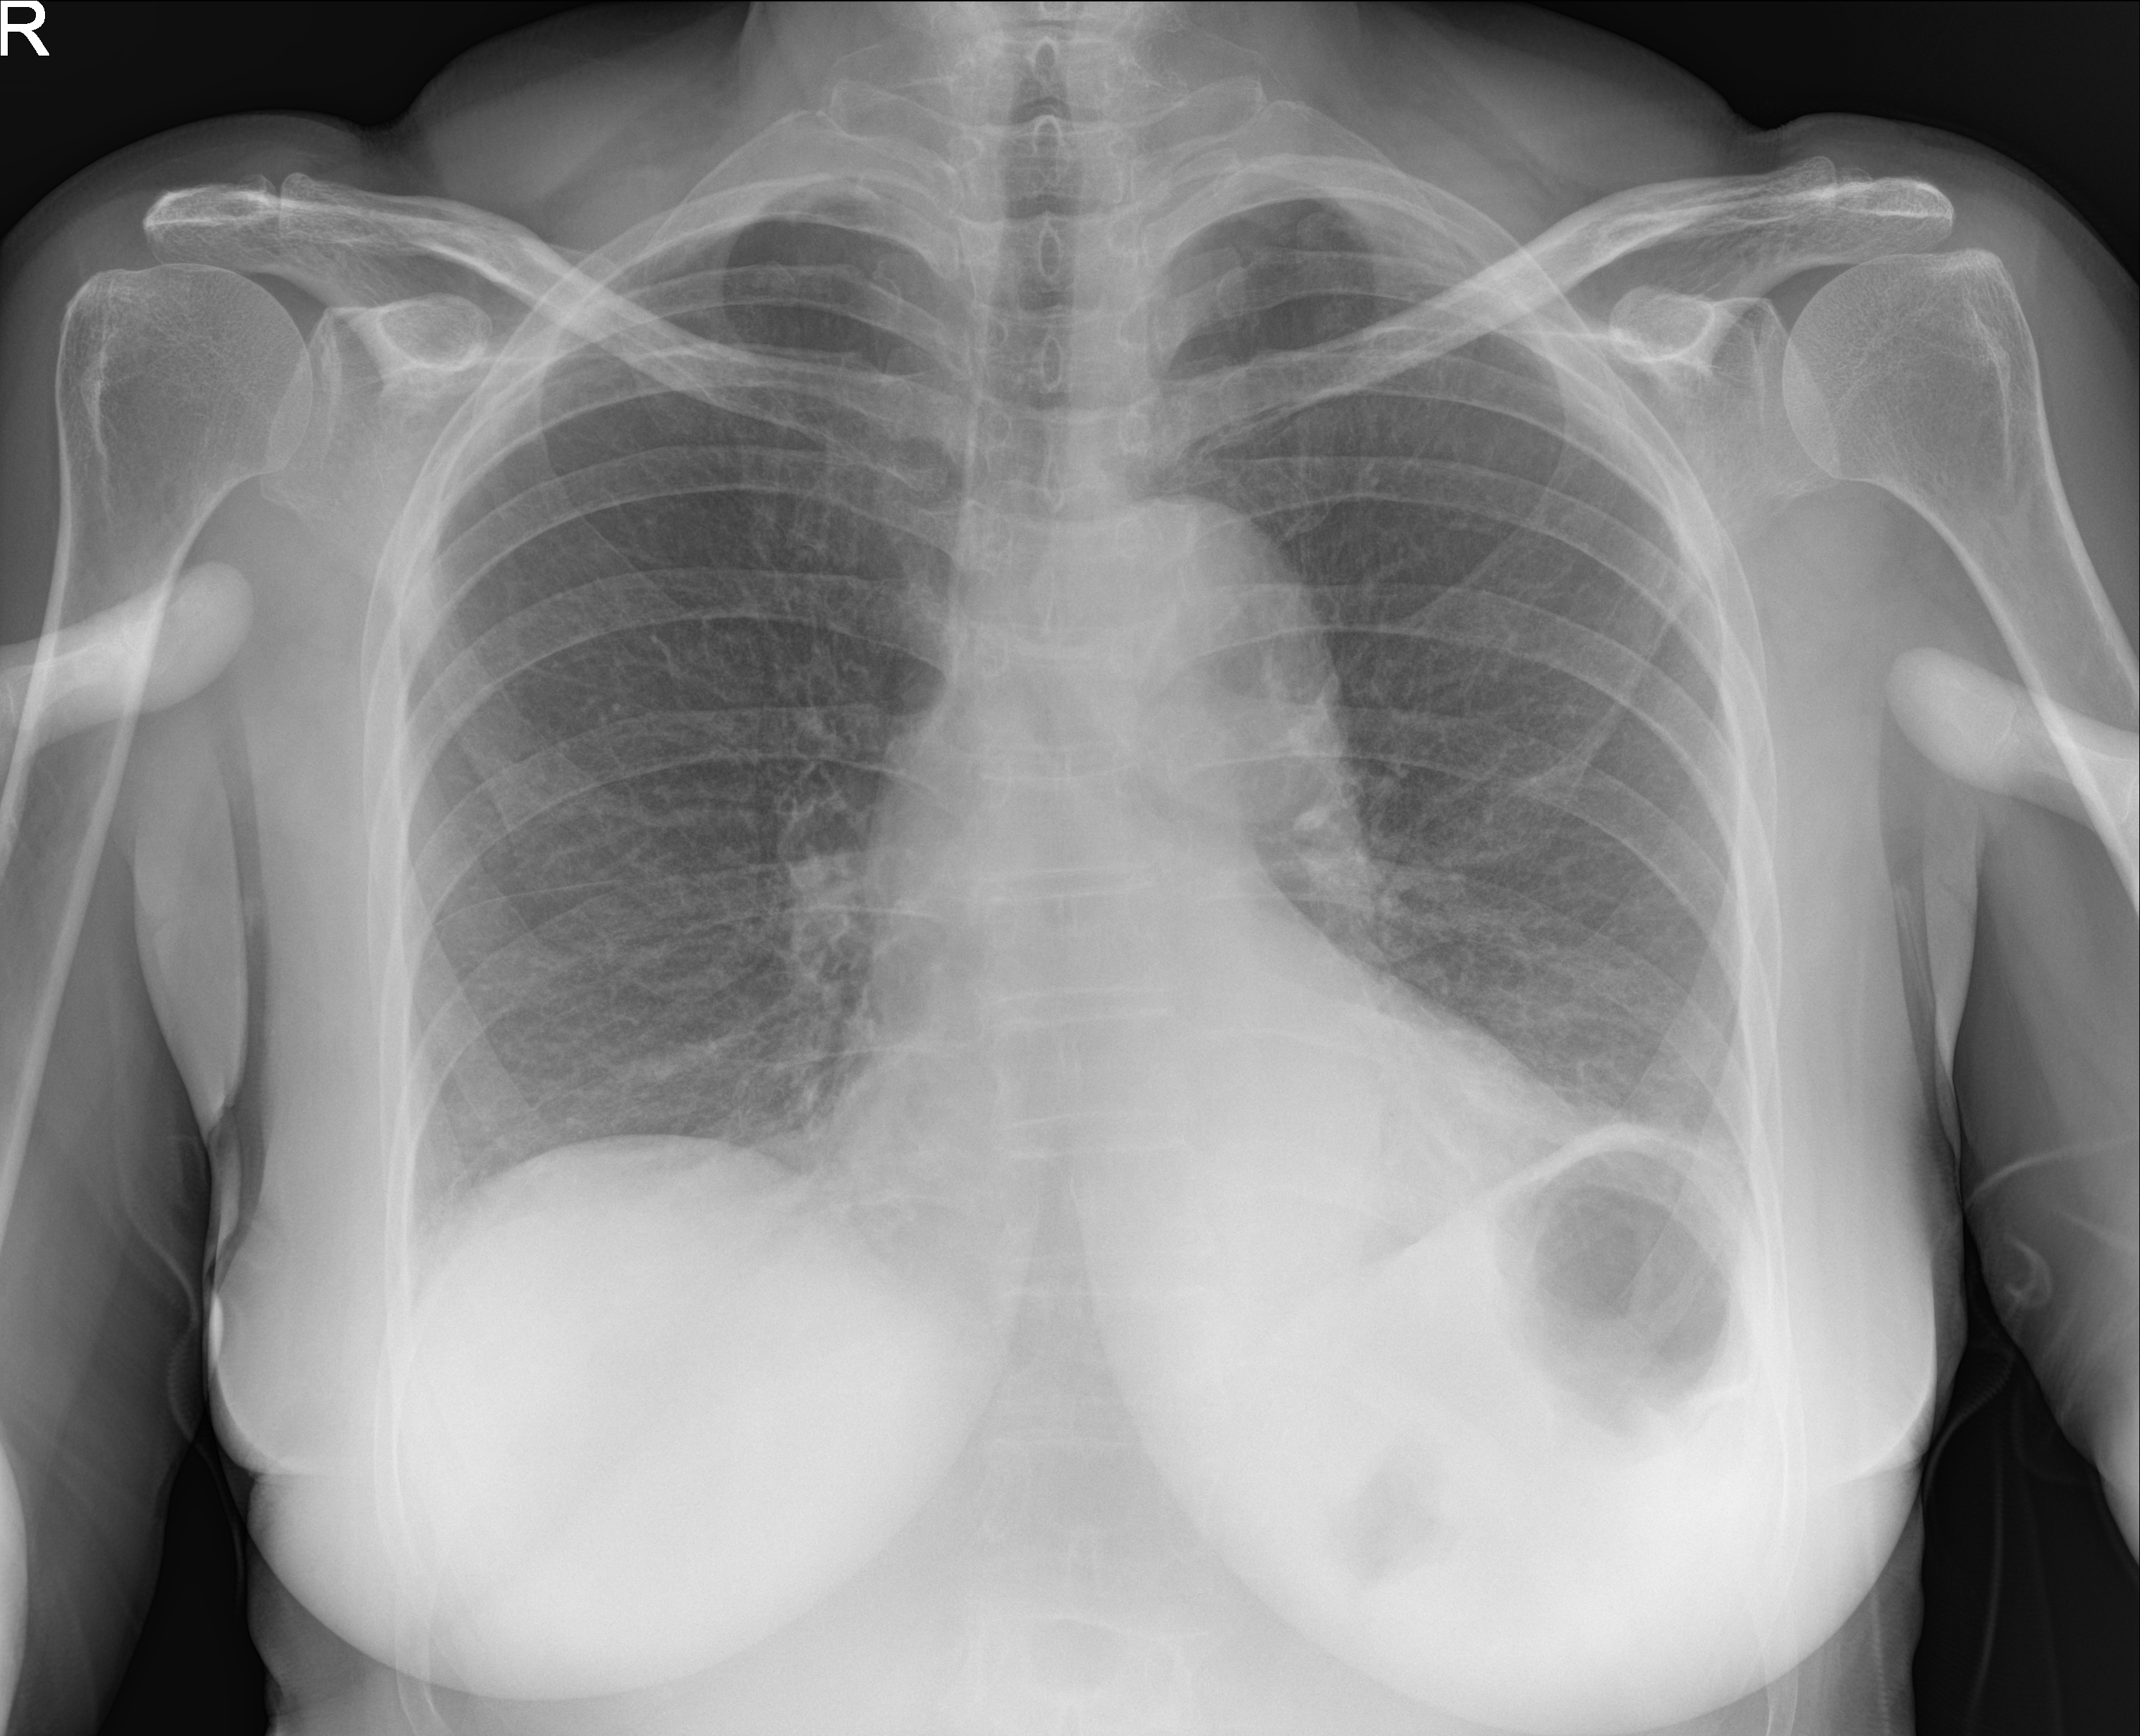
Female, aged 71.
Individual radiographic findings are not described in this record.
This is a chest radiograph in the posteroanterior (PA) projection.
SARS-CoV-2 swab:
Negative (virus not detected).